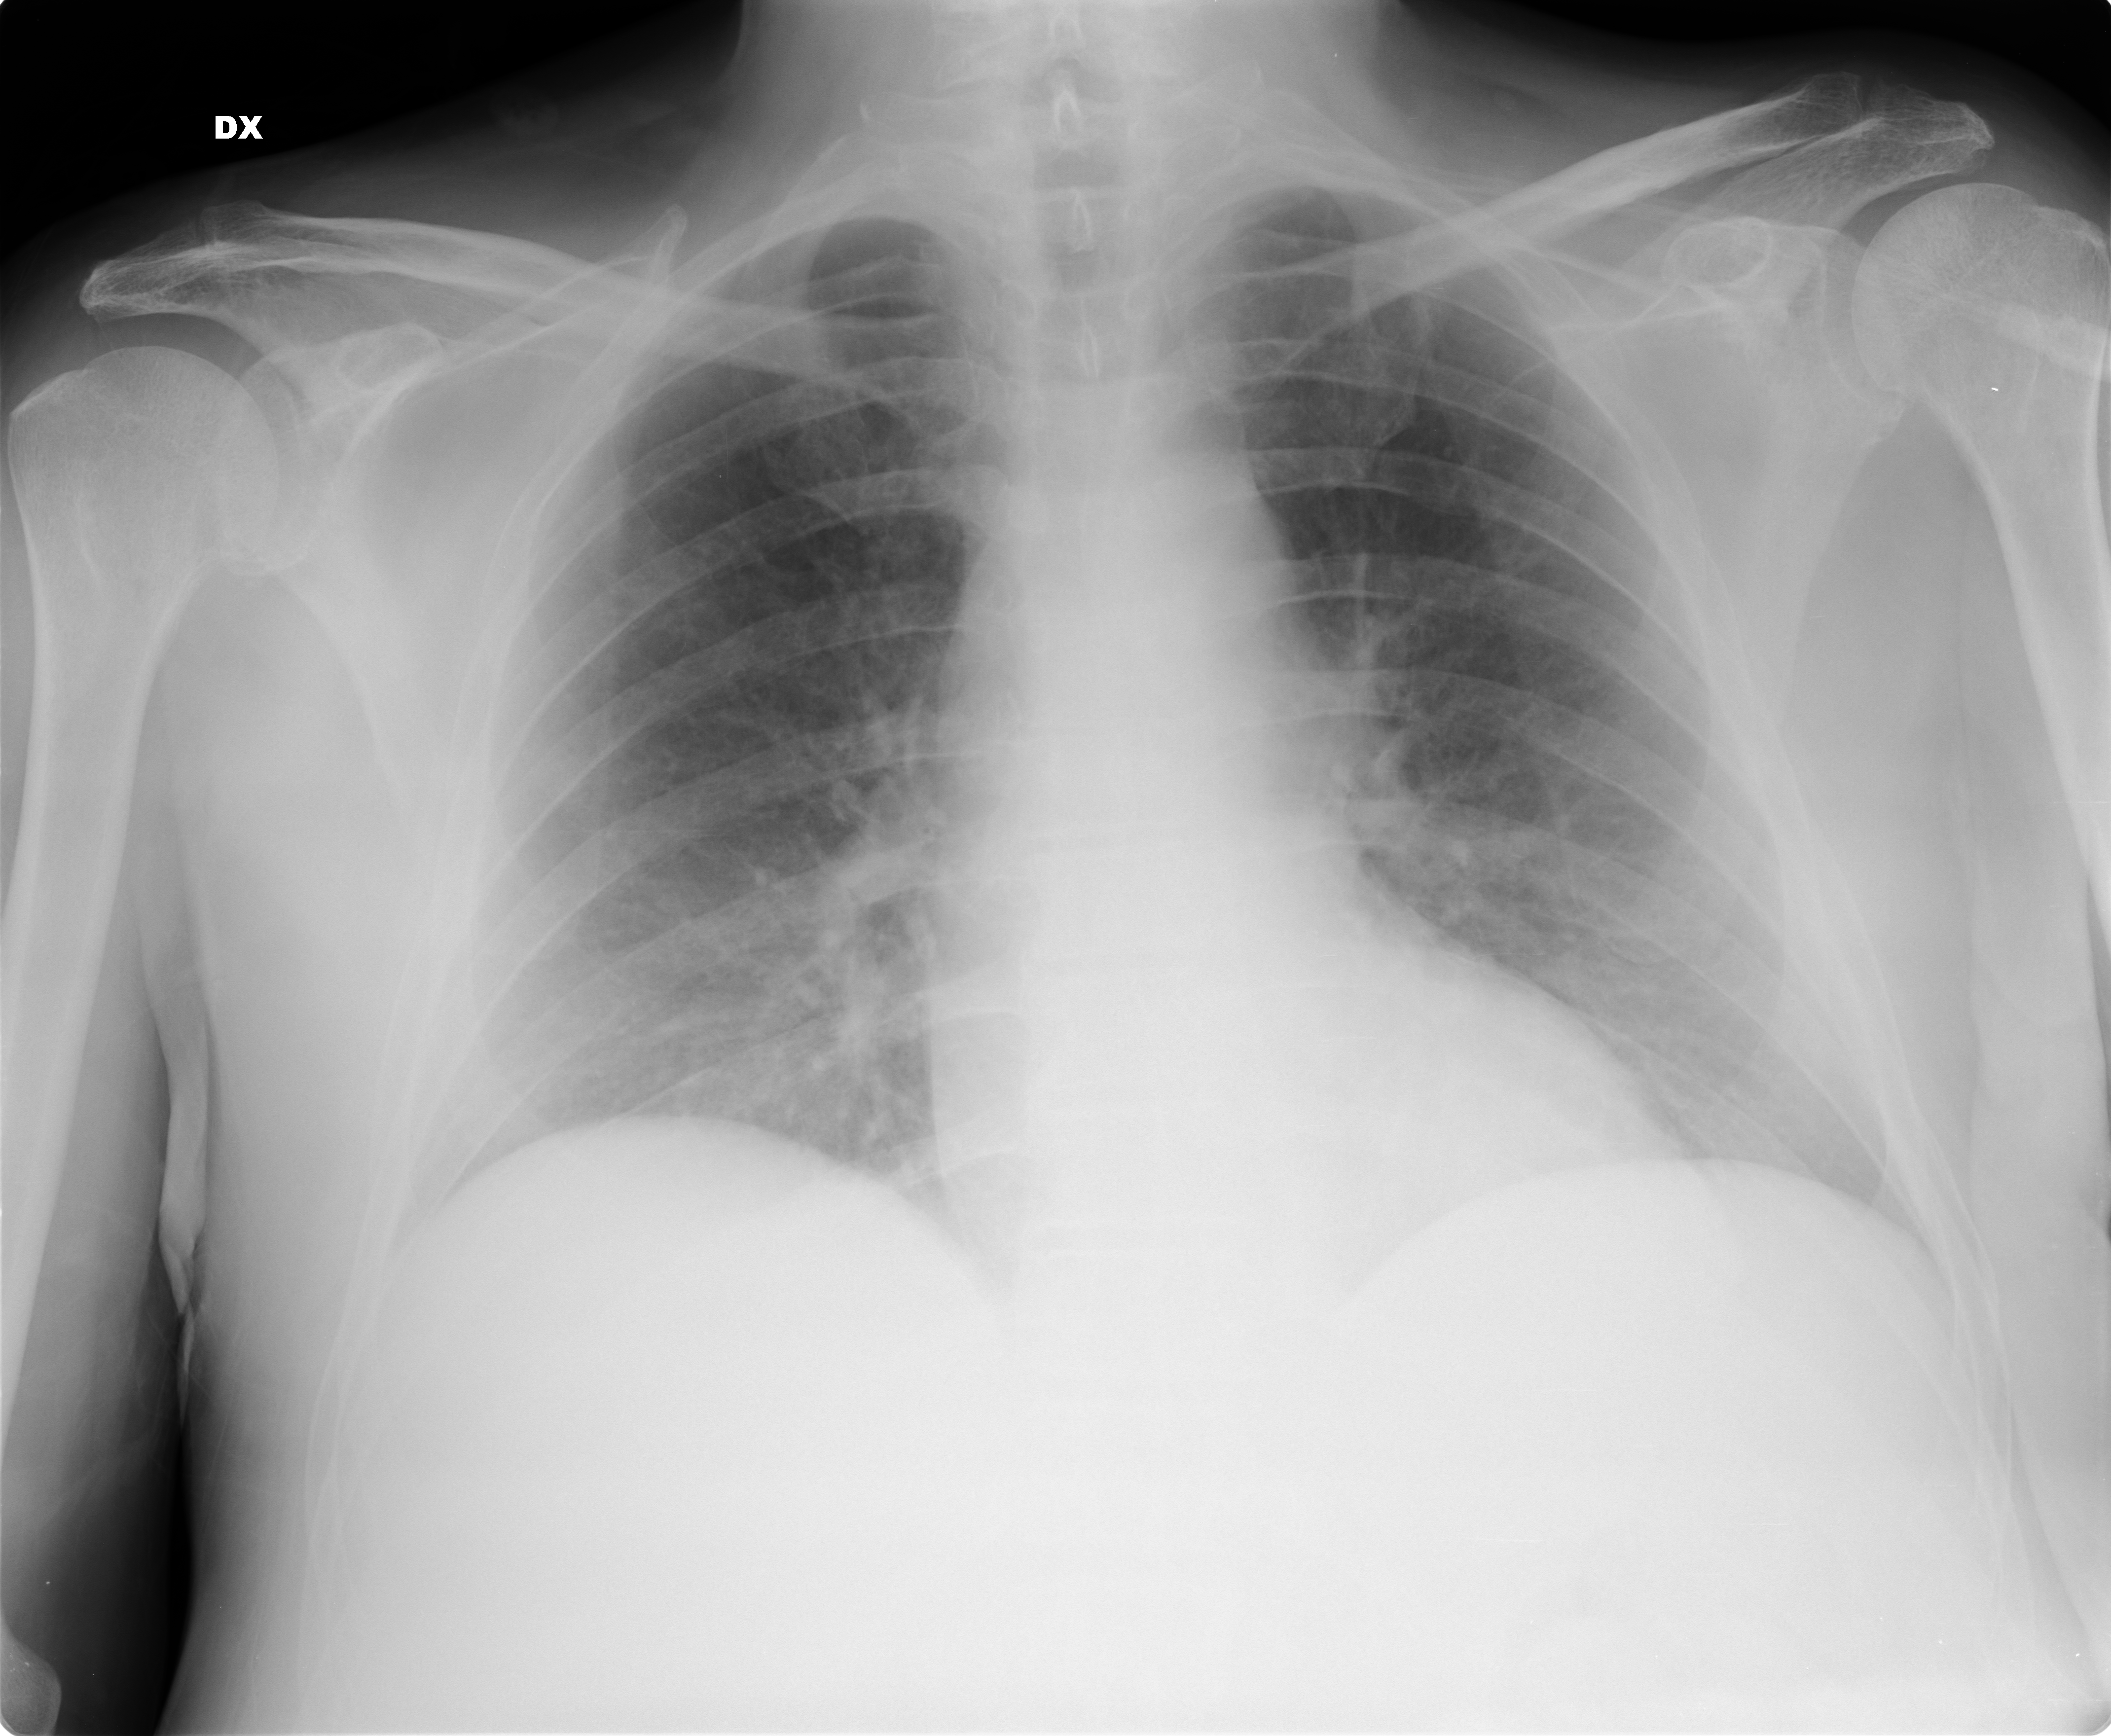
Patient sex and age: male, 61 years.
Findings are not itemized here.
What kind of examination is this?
Chest radiograph.
Laboratory testing of a nasopharyngeal swab was negative for SARS-CoV-2.
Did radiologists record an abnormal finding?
No. On radiologist review, no apparent lung pathology was seen.